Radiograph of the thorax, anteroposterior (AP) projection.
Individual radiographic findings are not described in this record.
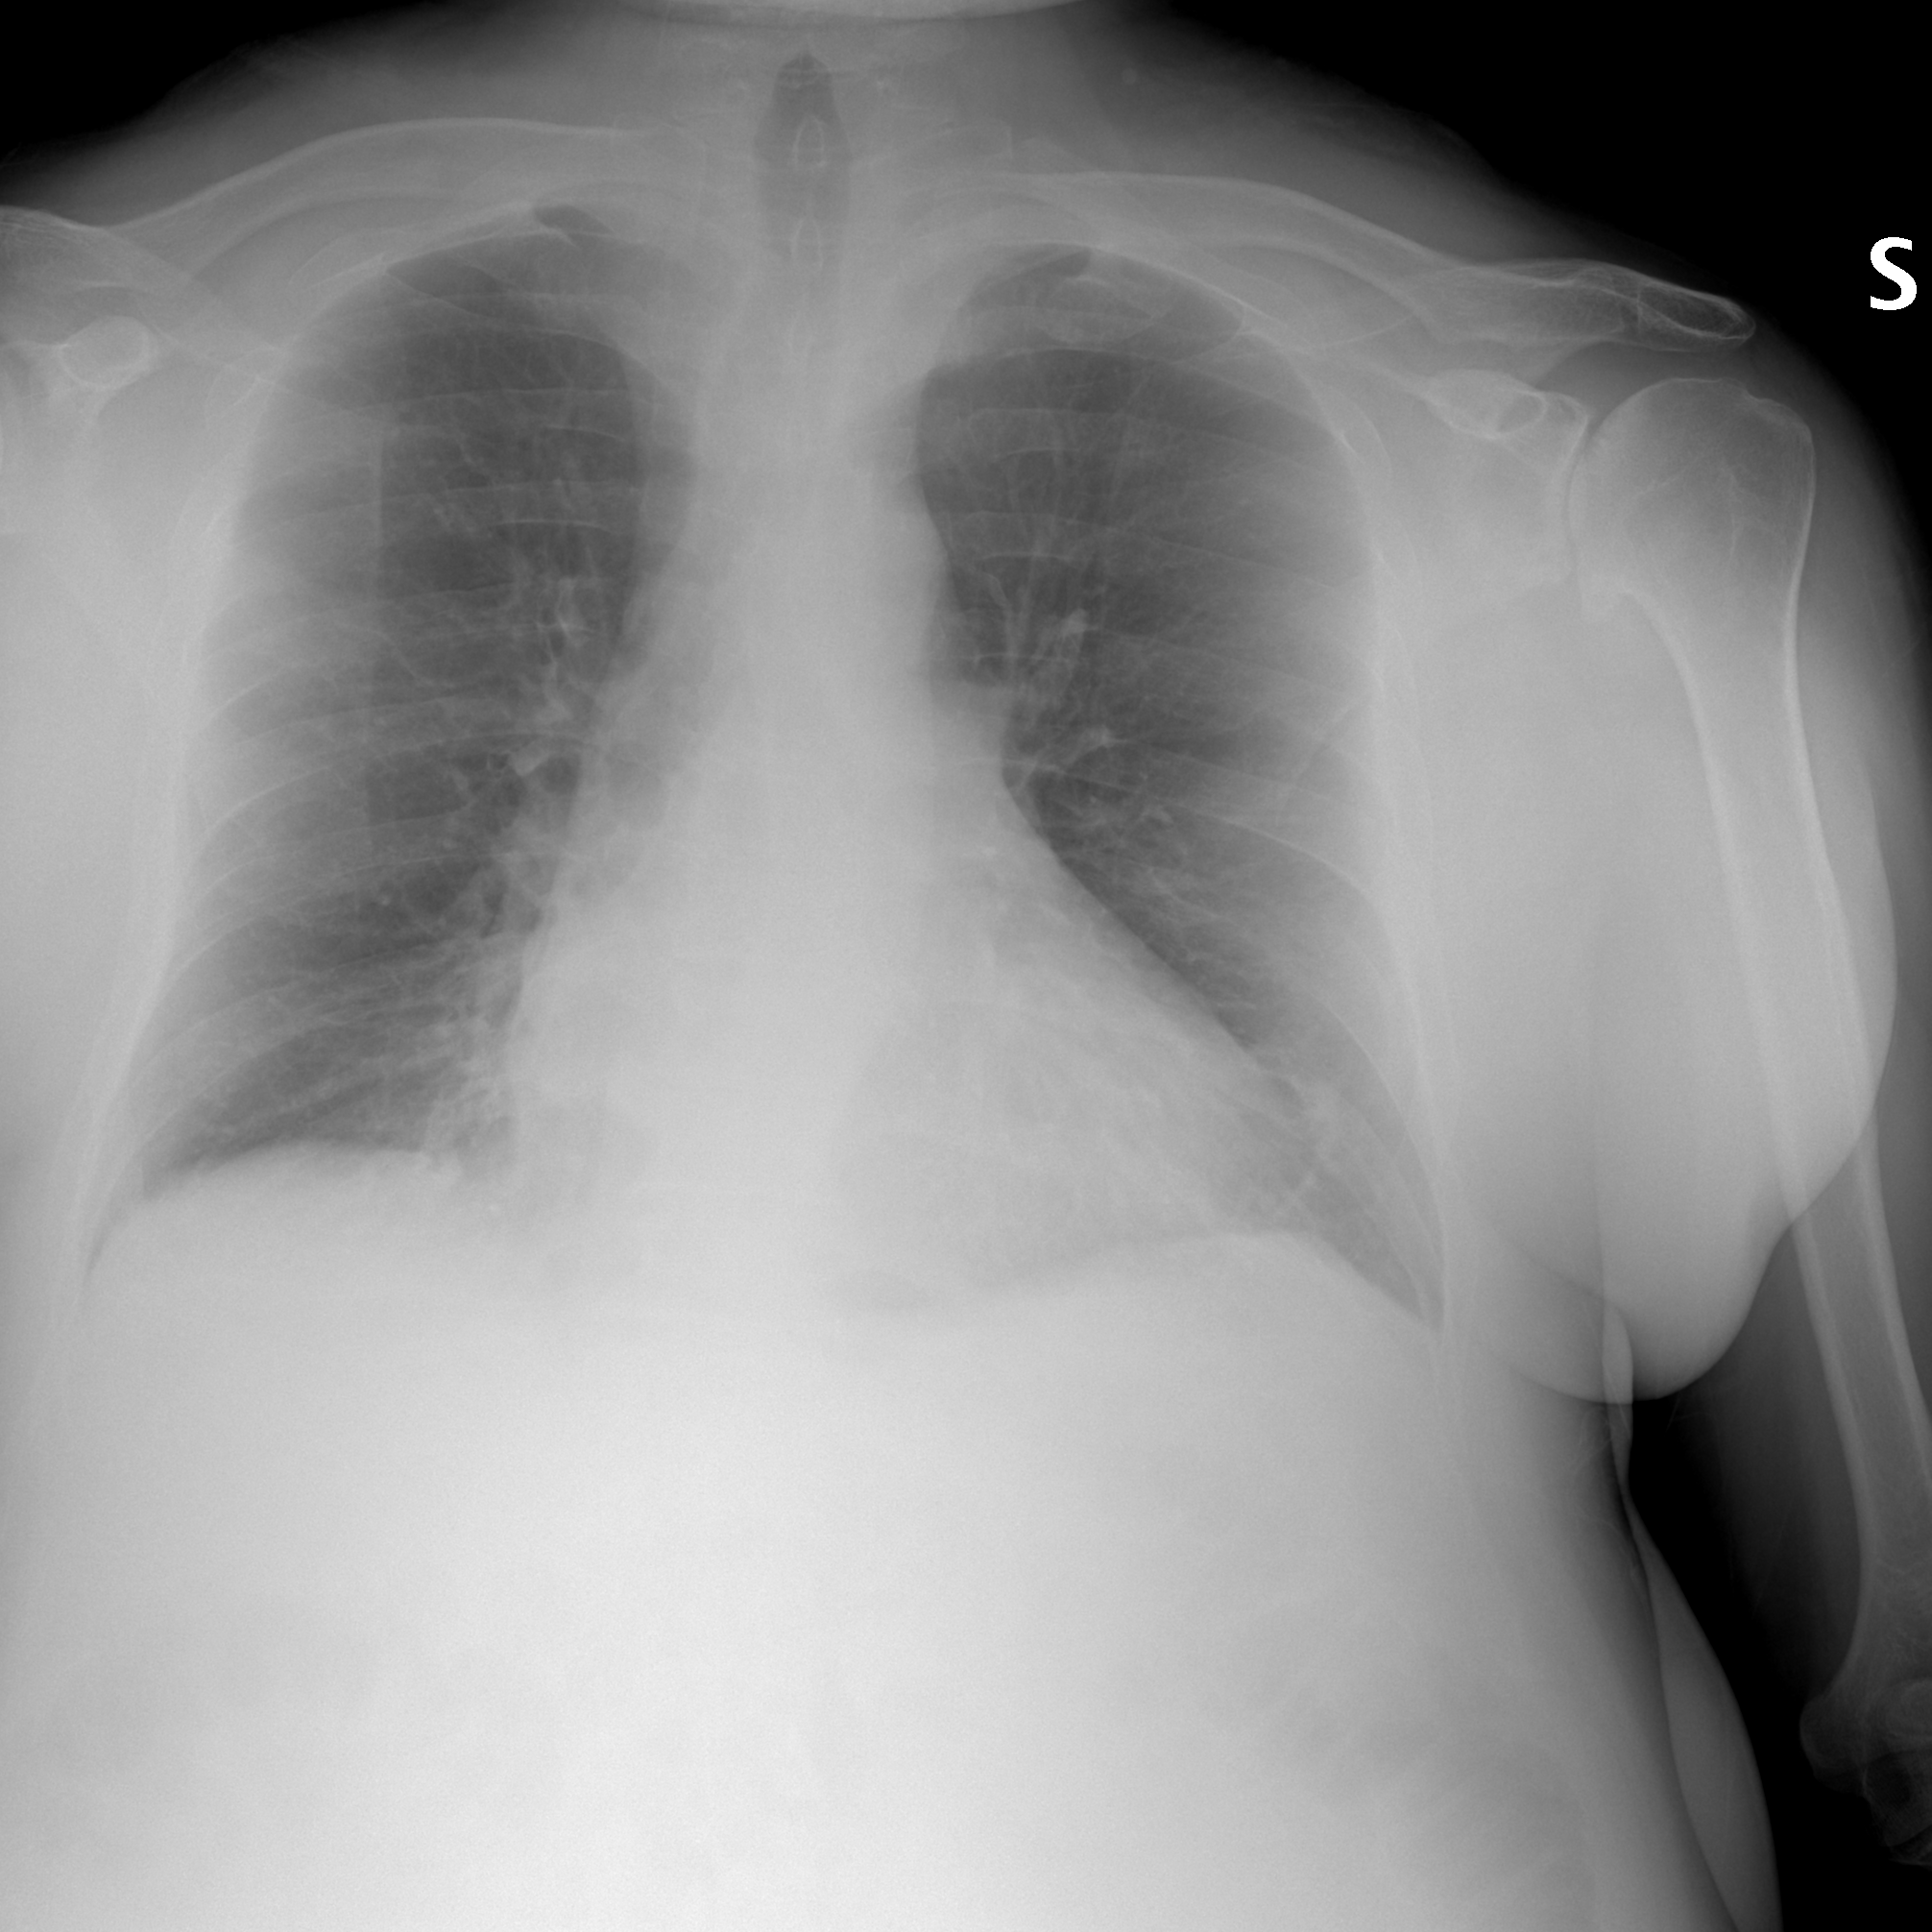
The patient's COVID-19 swab test came back positive.